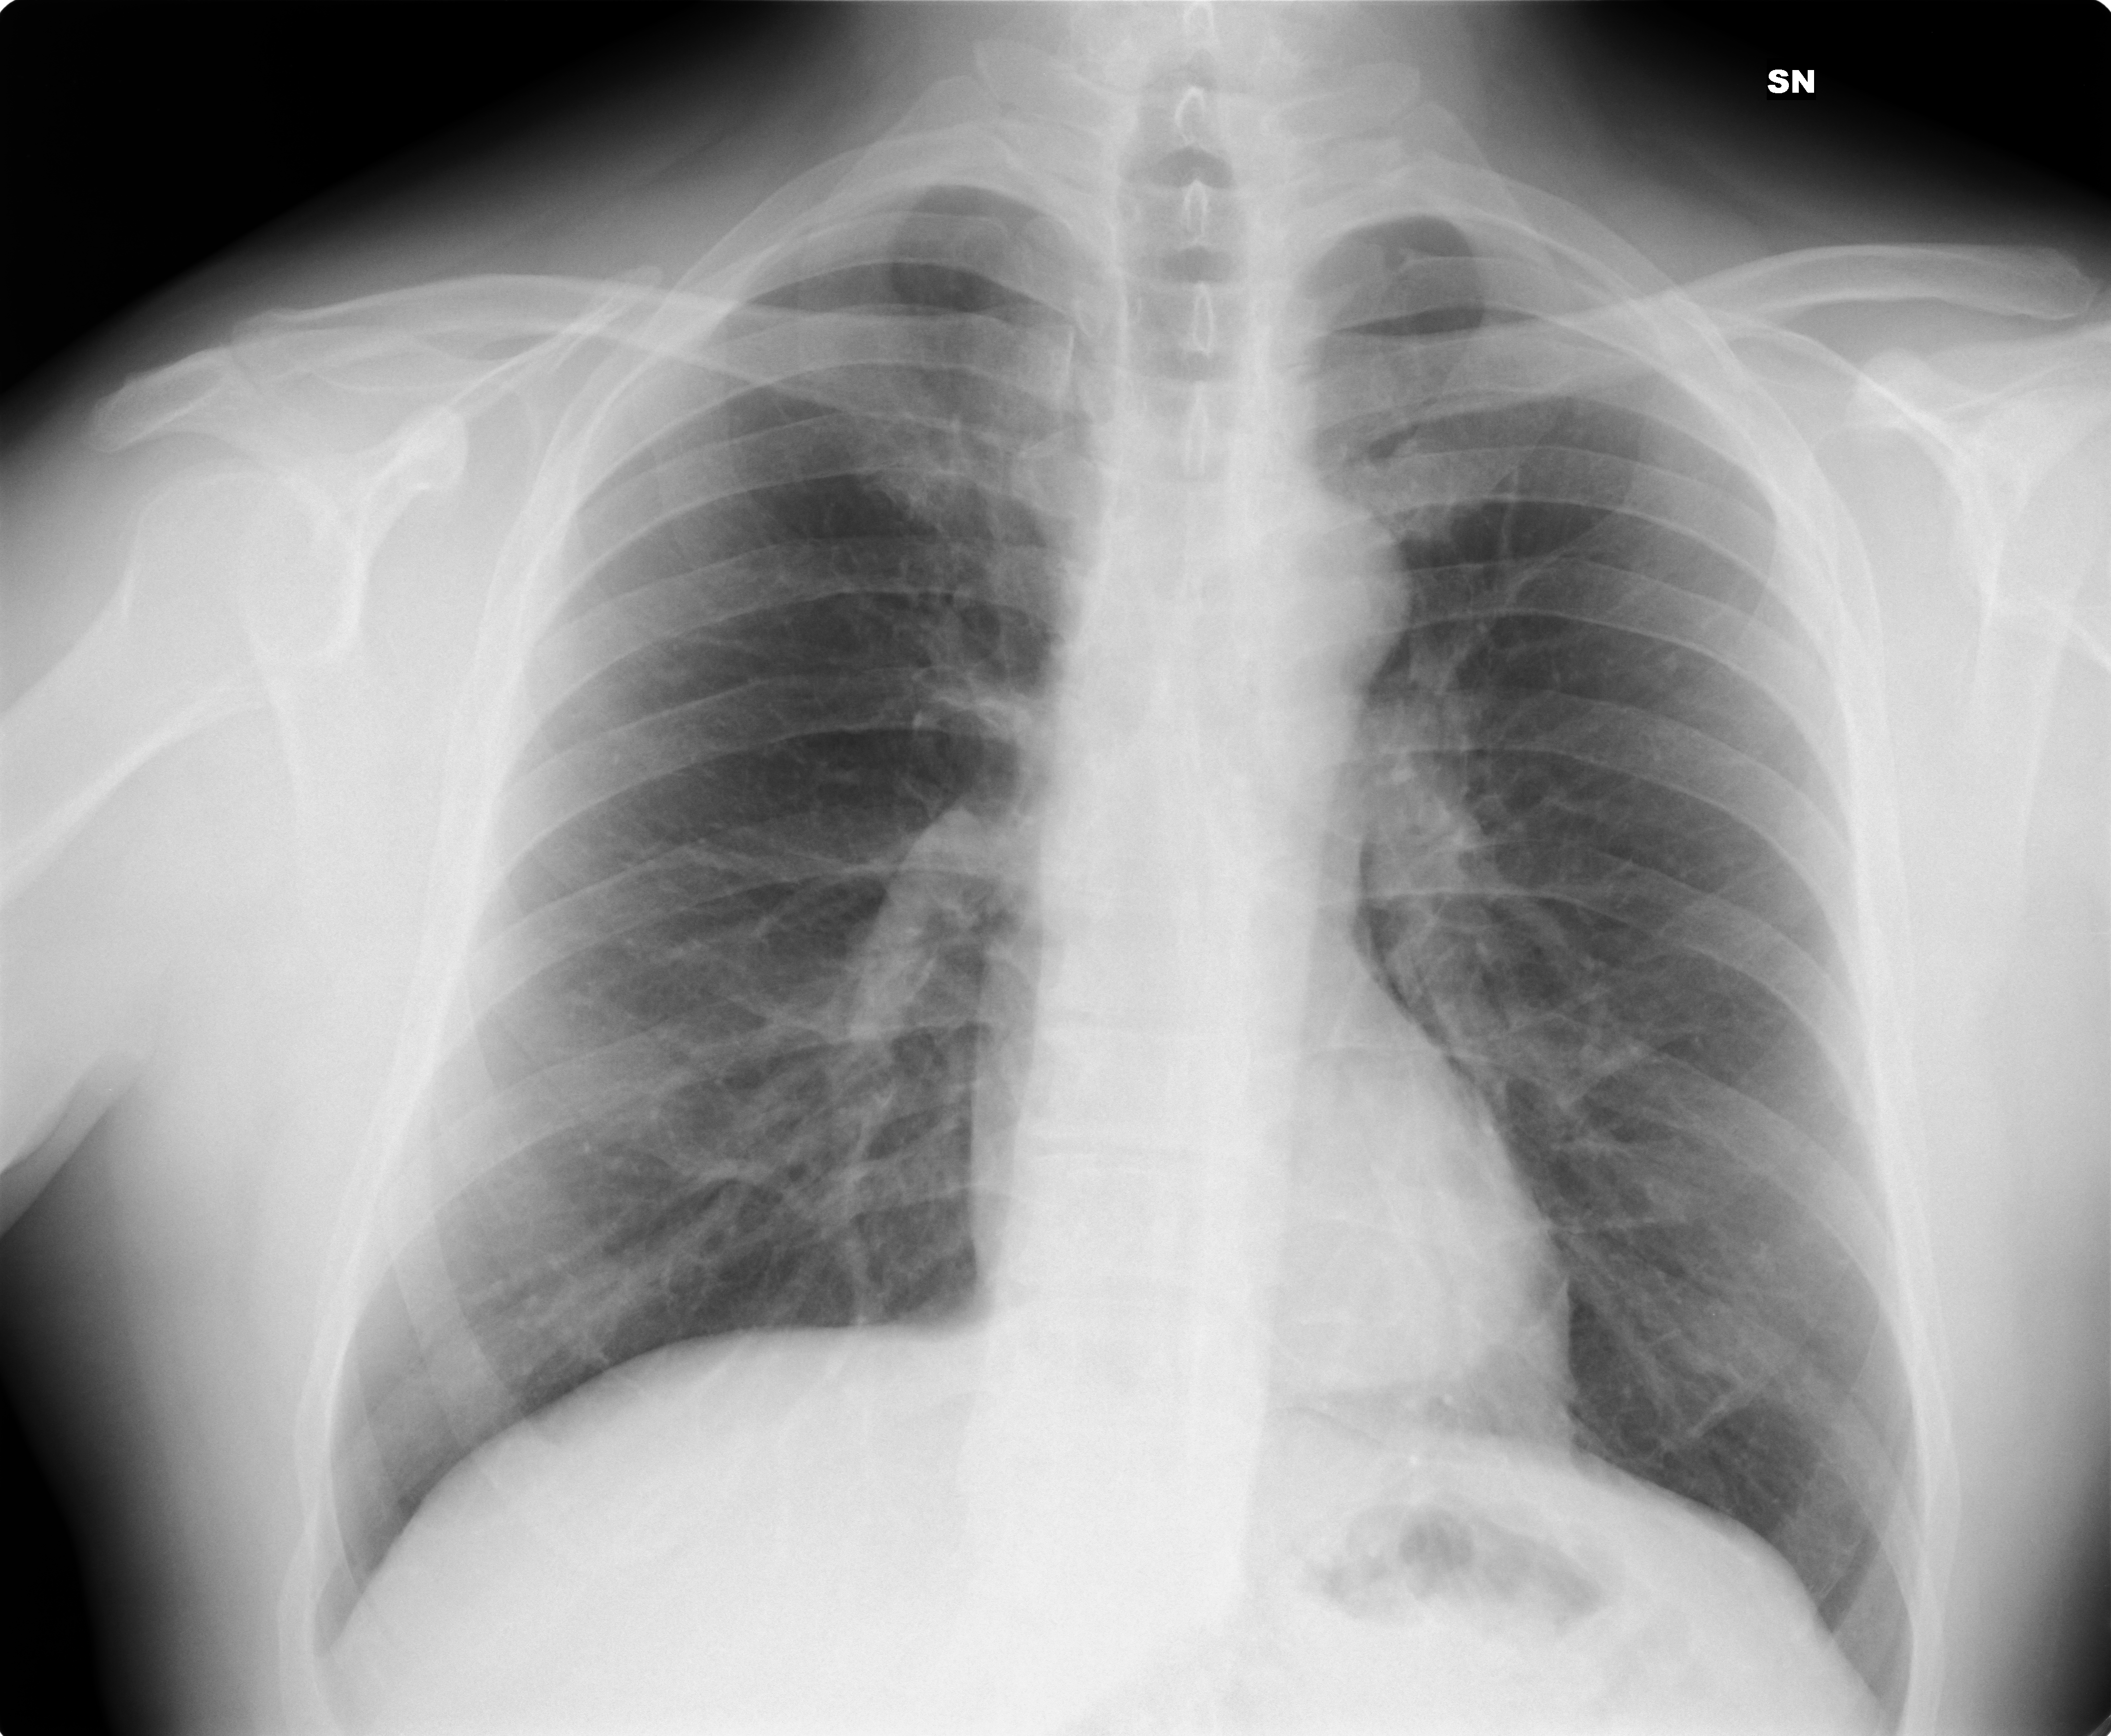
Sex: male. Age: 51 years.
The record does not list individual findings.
This is a radiograph of the chest.
The nasopharyngeal swab was positive for SARS-CoV-2.
The radiologists saw no apparent lung abnormality.